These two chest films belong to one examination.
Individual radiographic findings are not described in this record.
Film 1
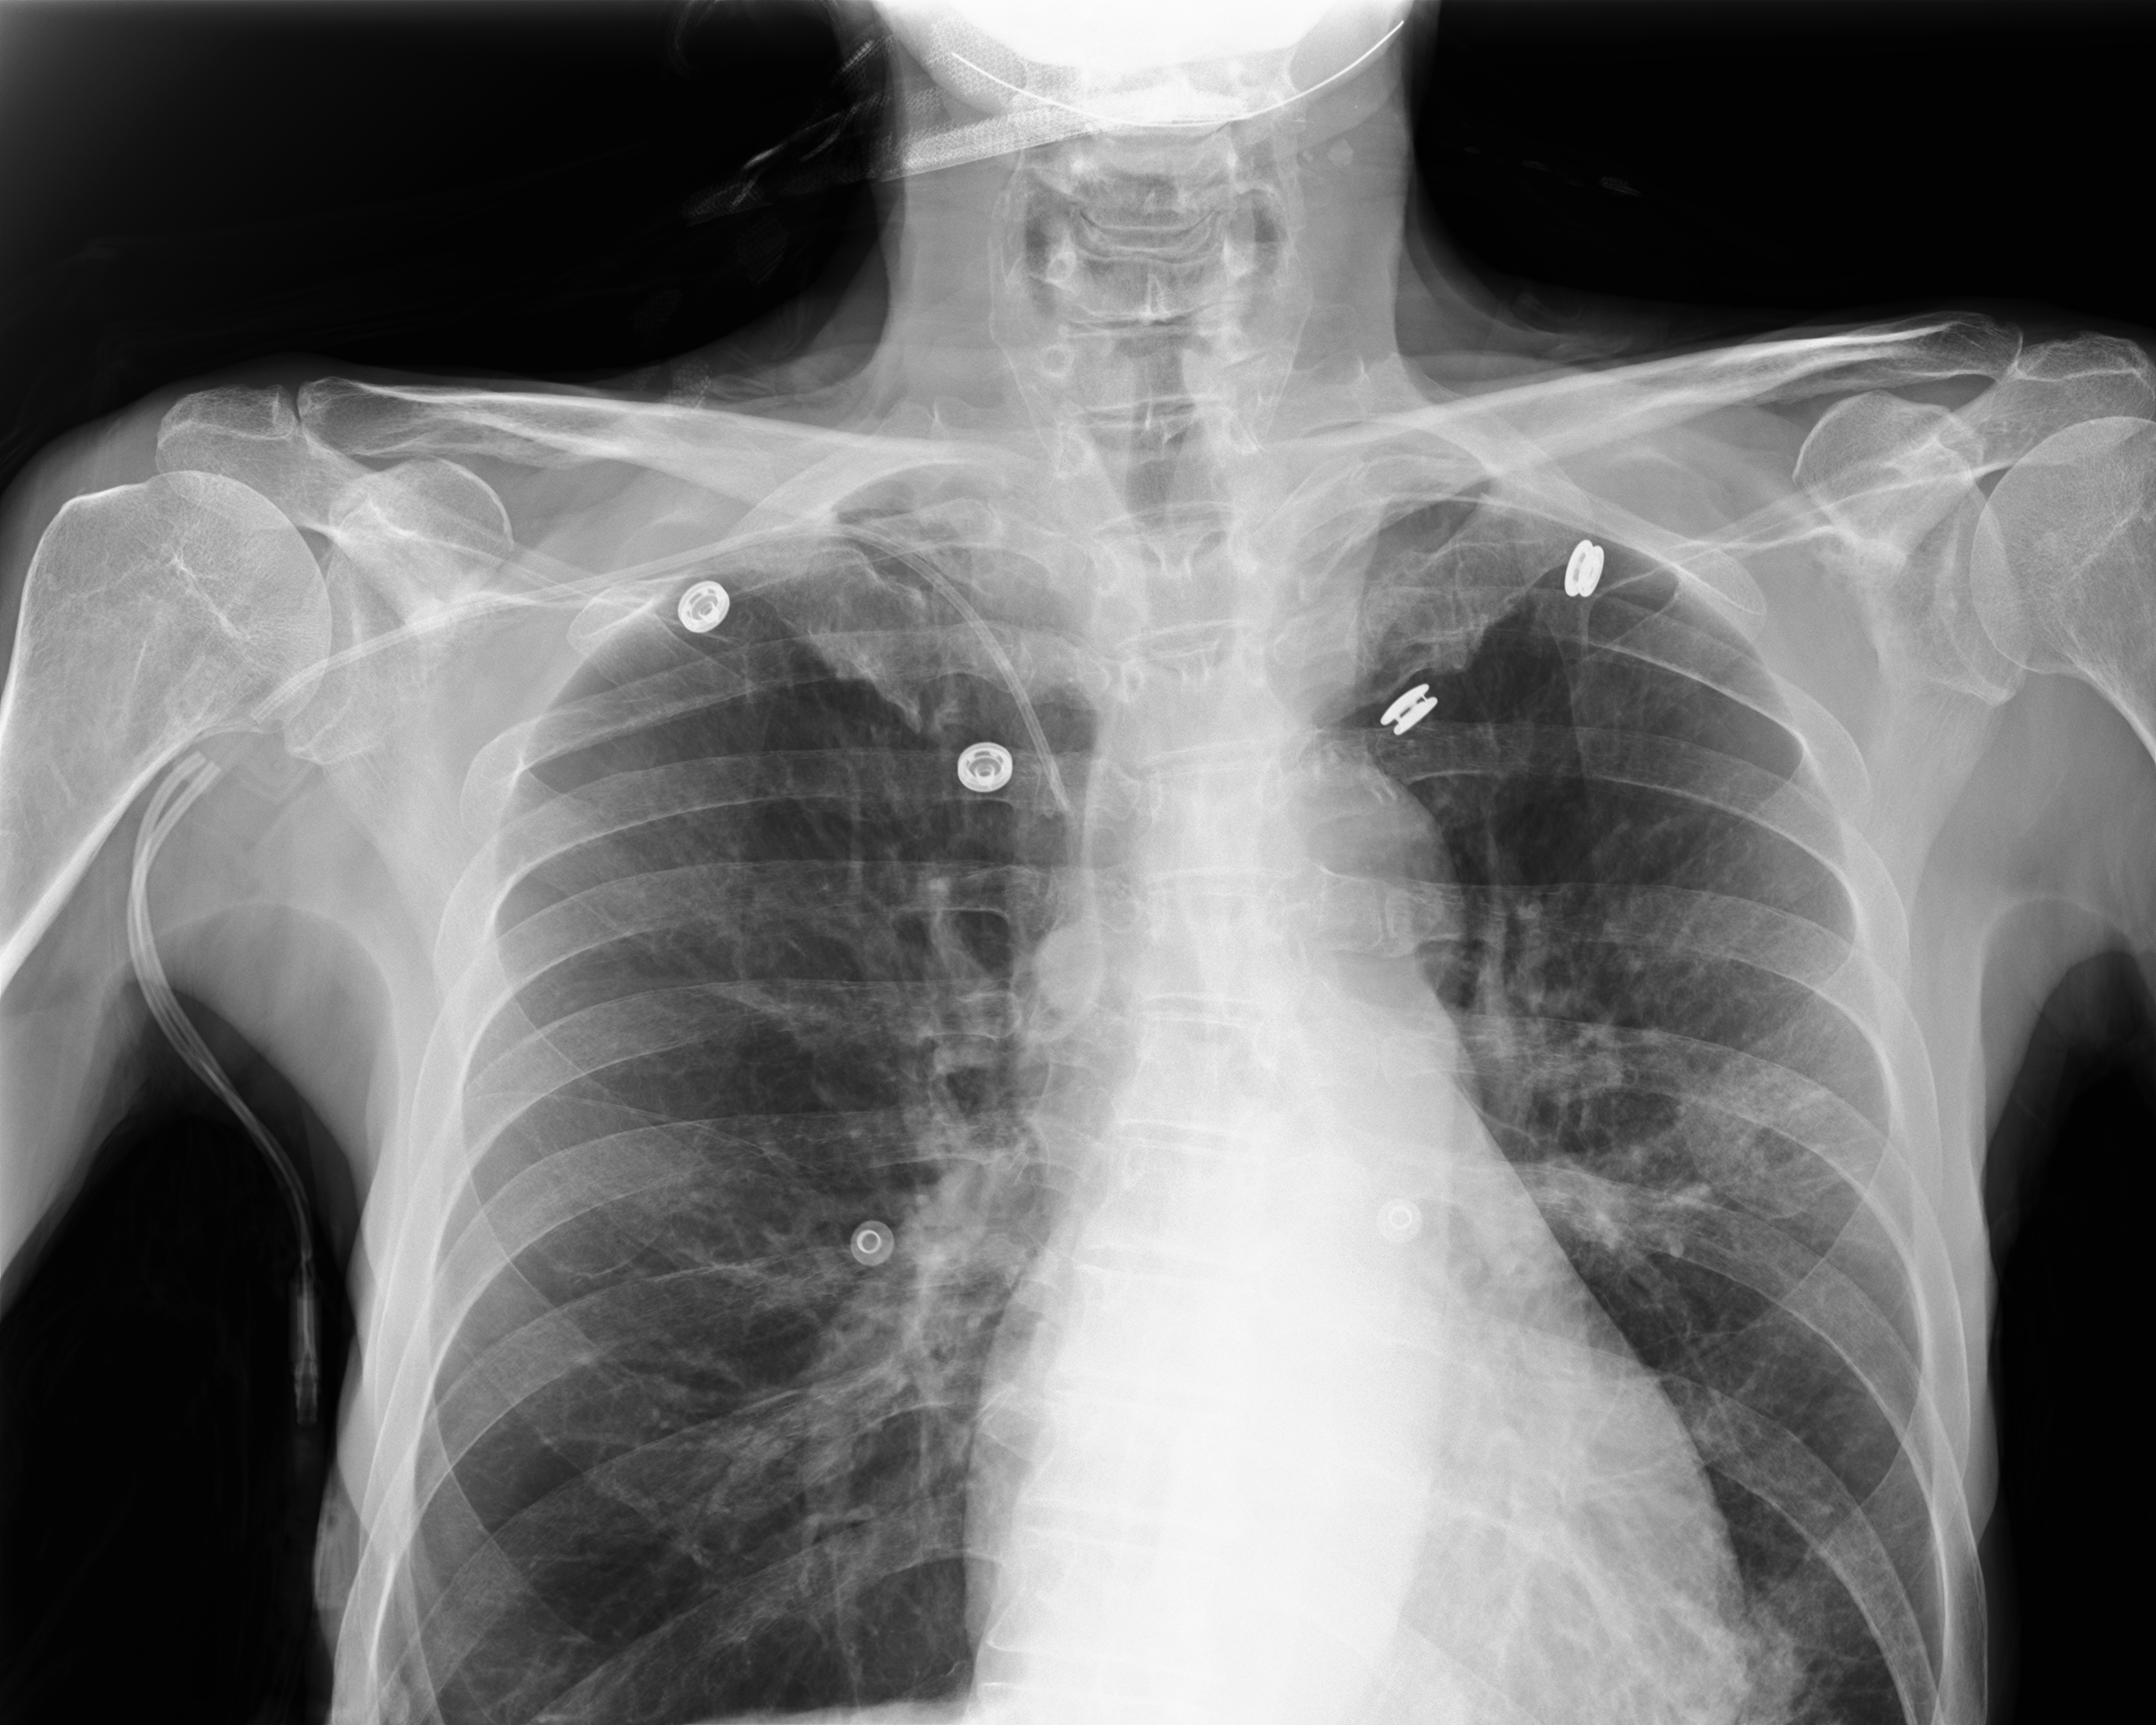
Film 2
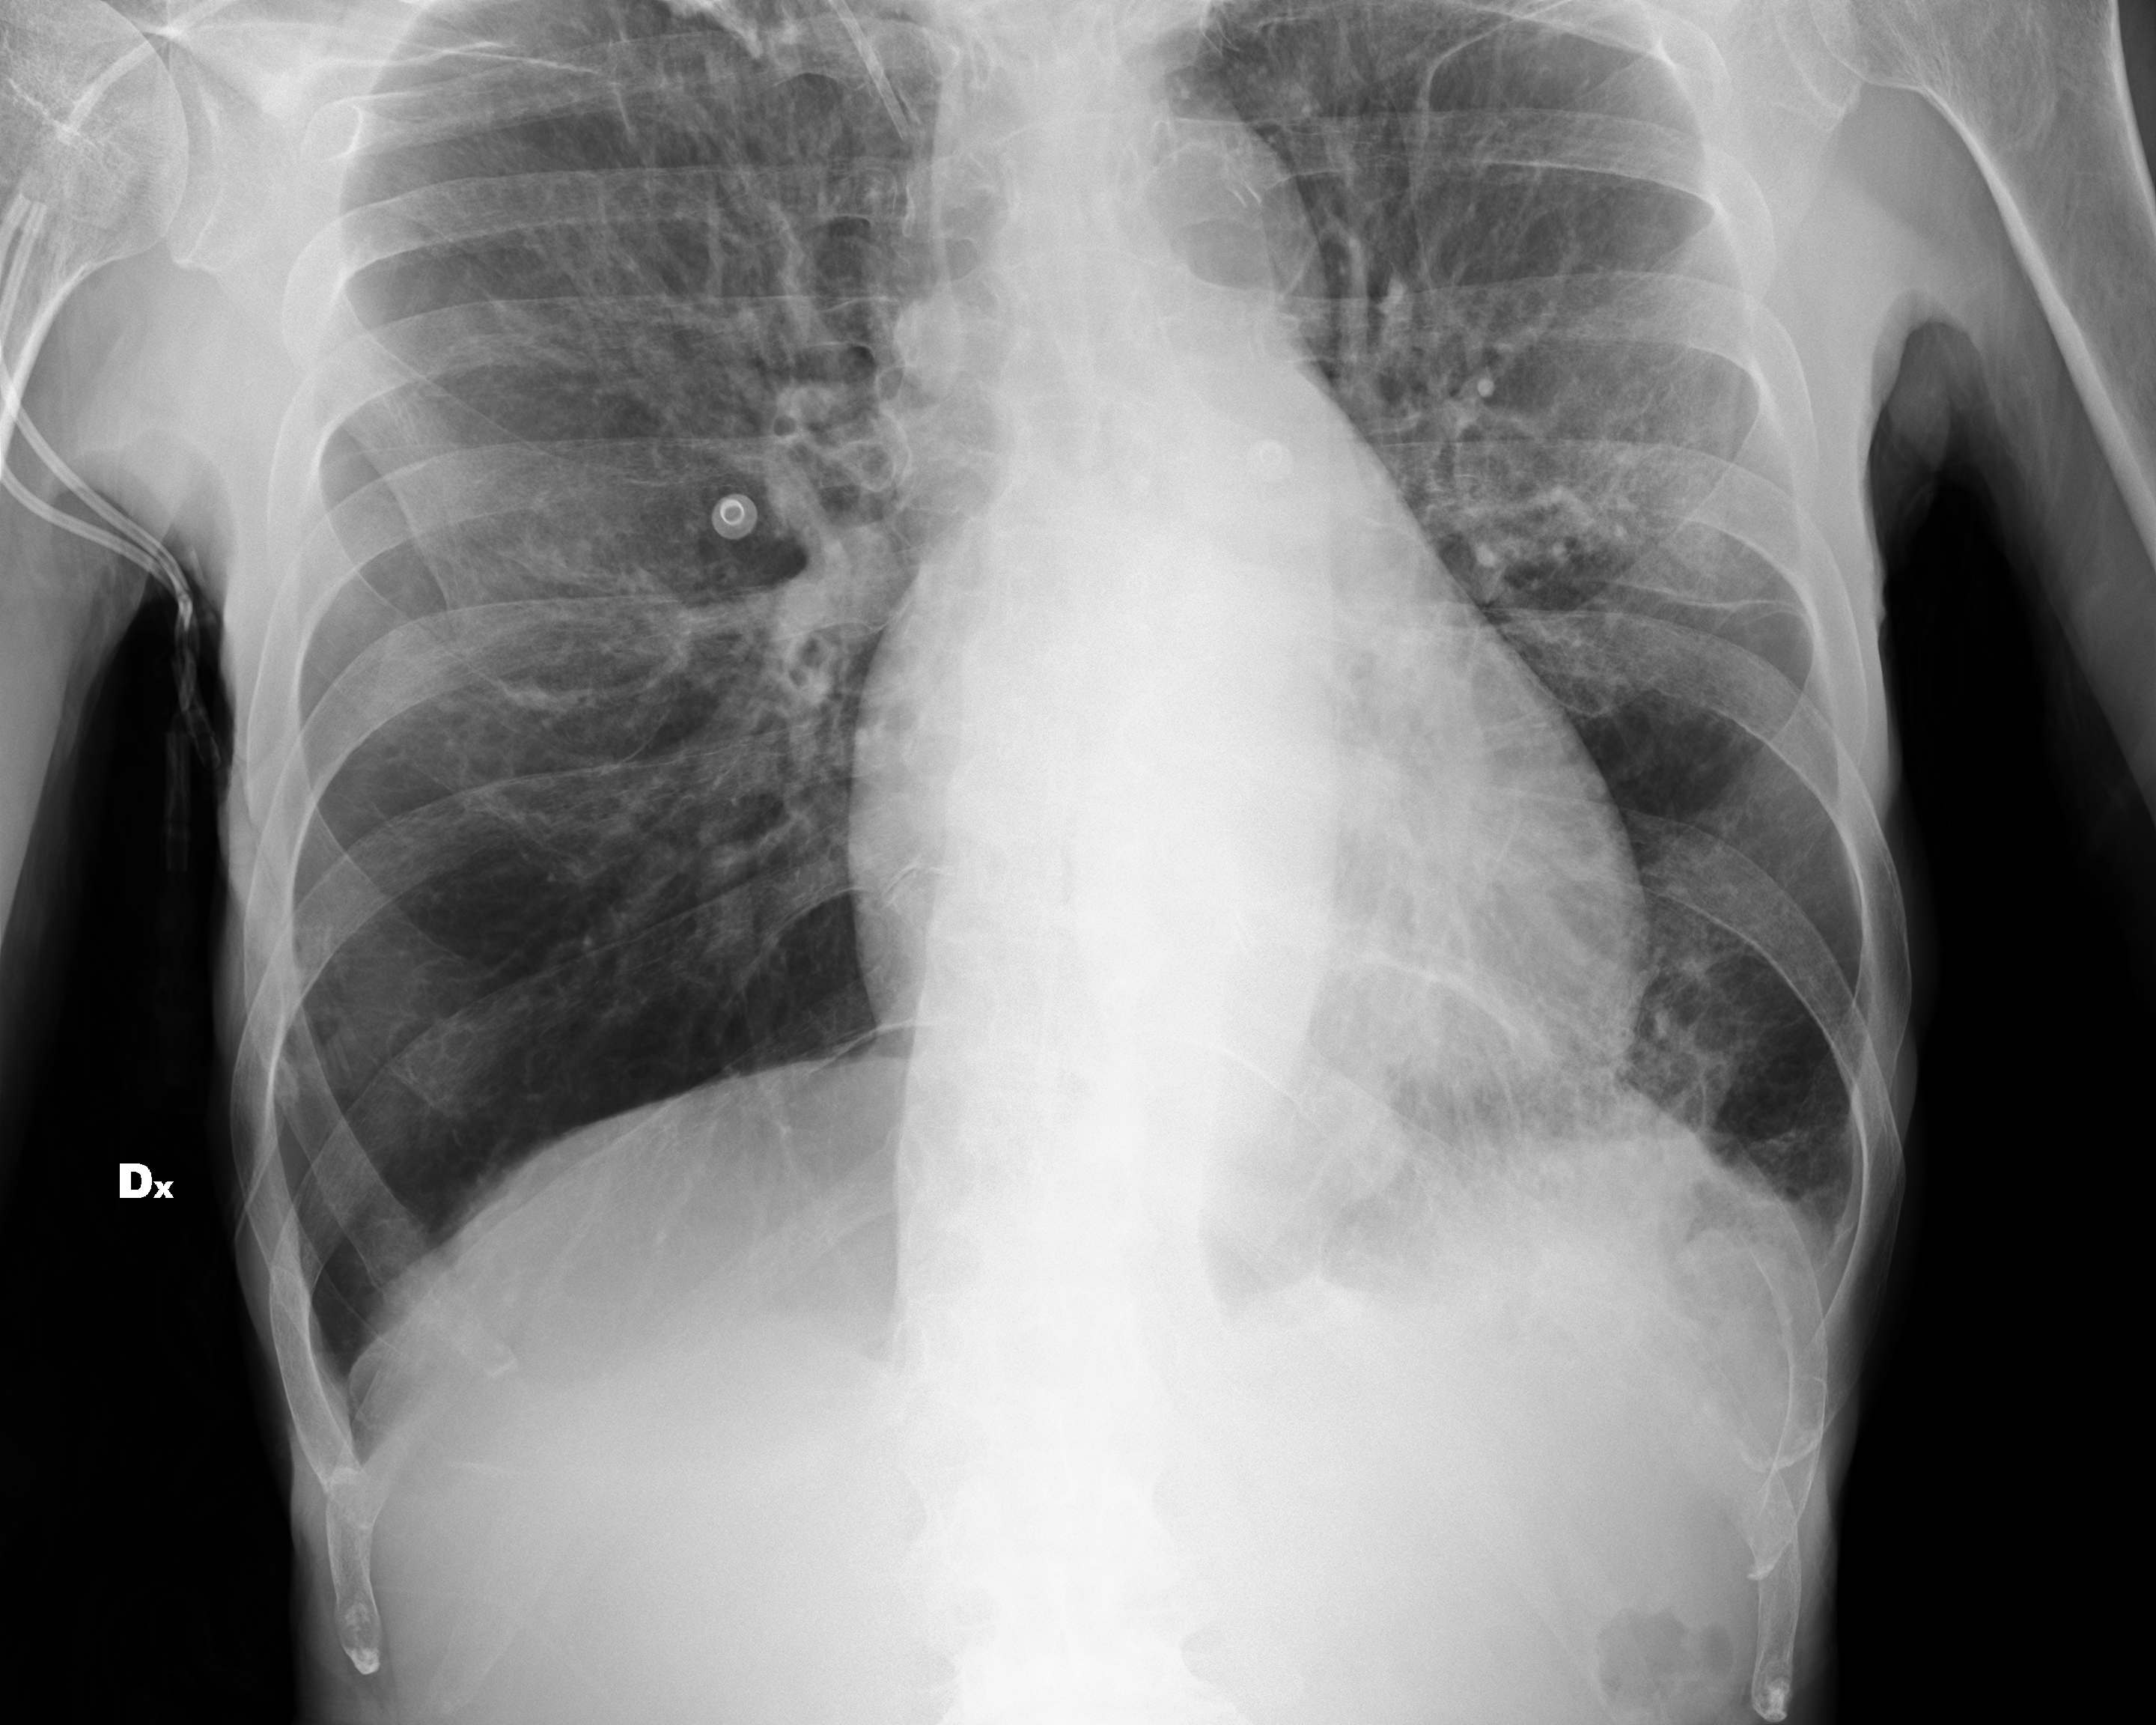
A nasopharyngeal swab confirmed SARS-CoV-2 infection in this patient.